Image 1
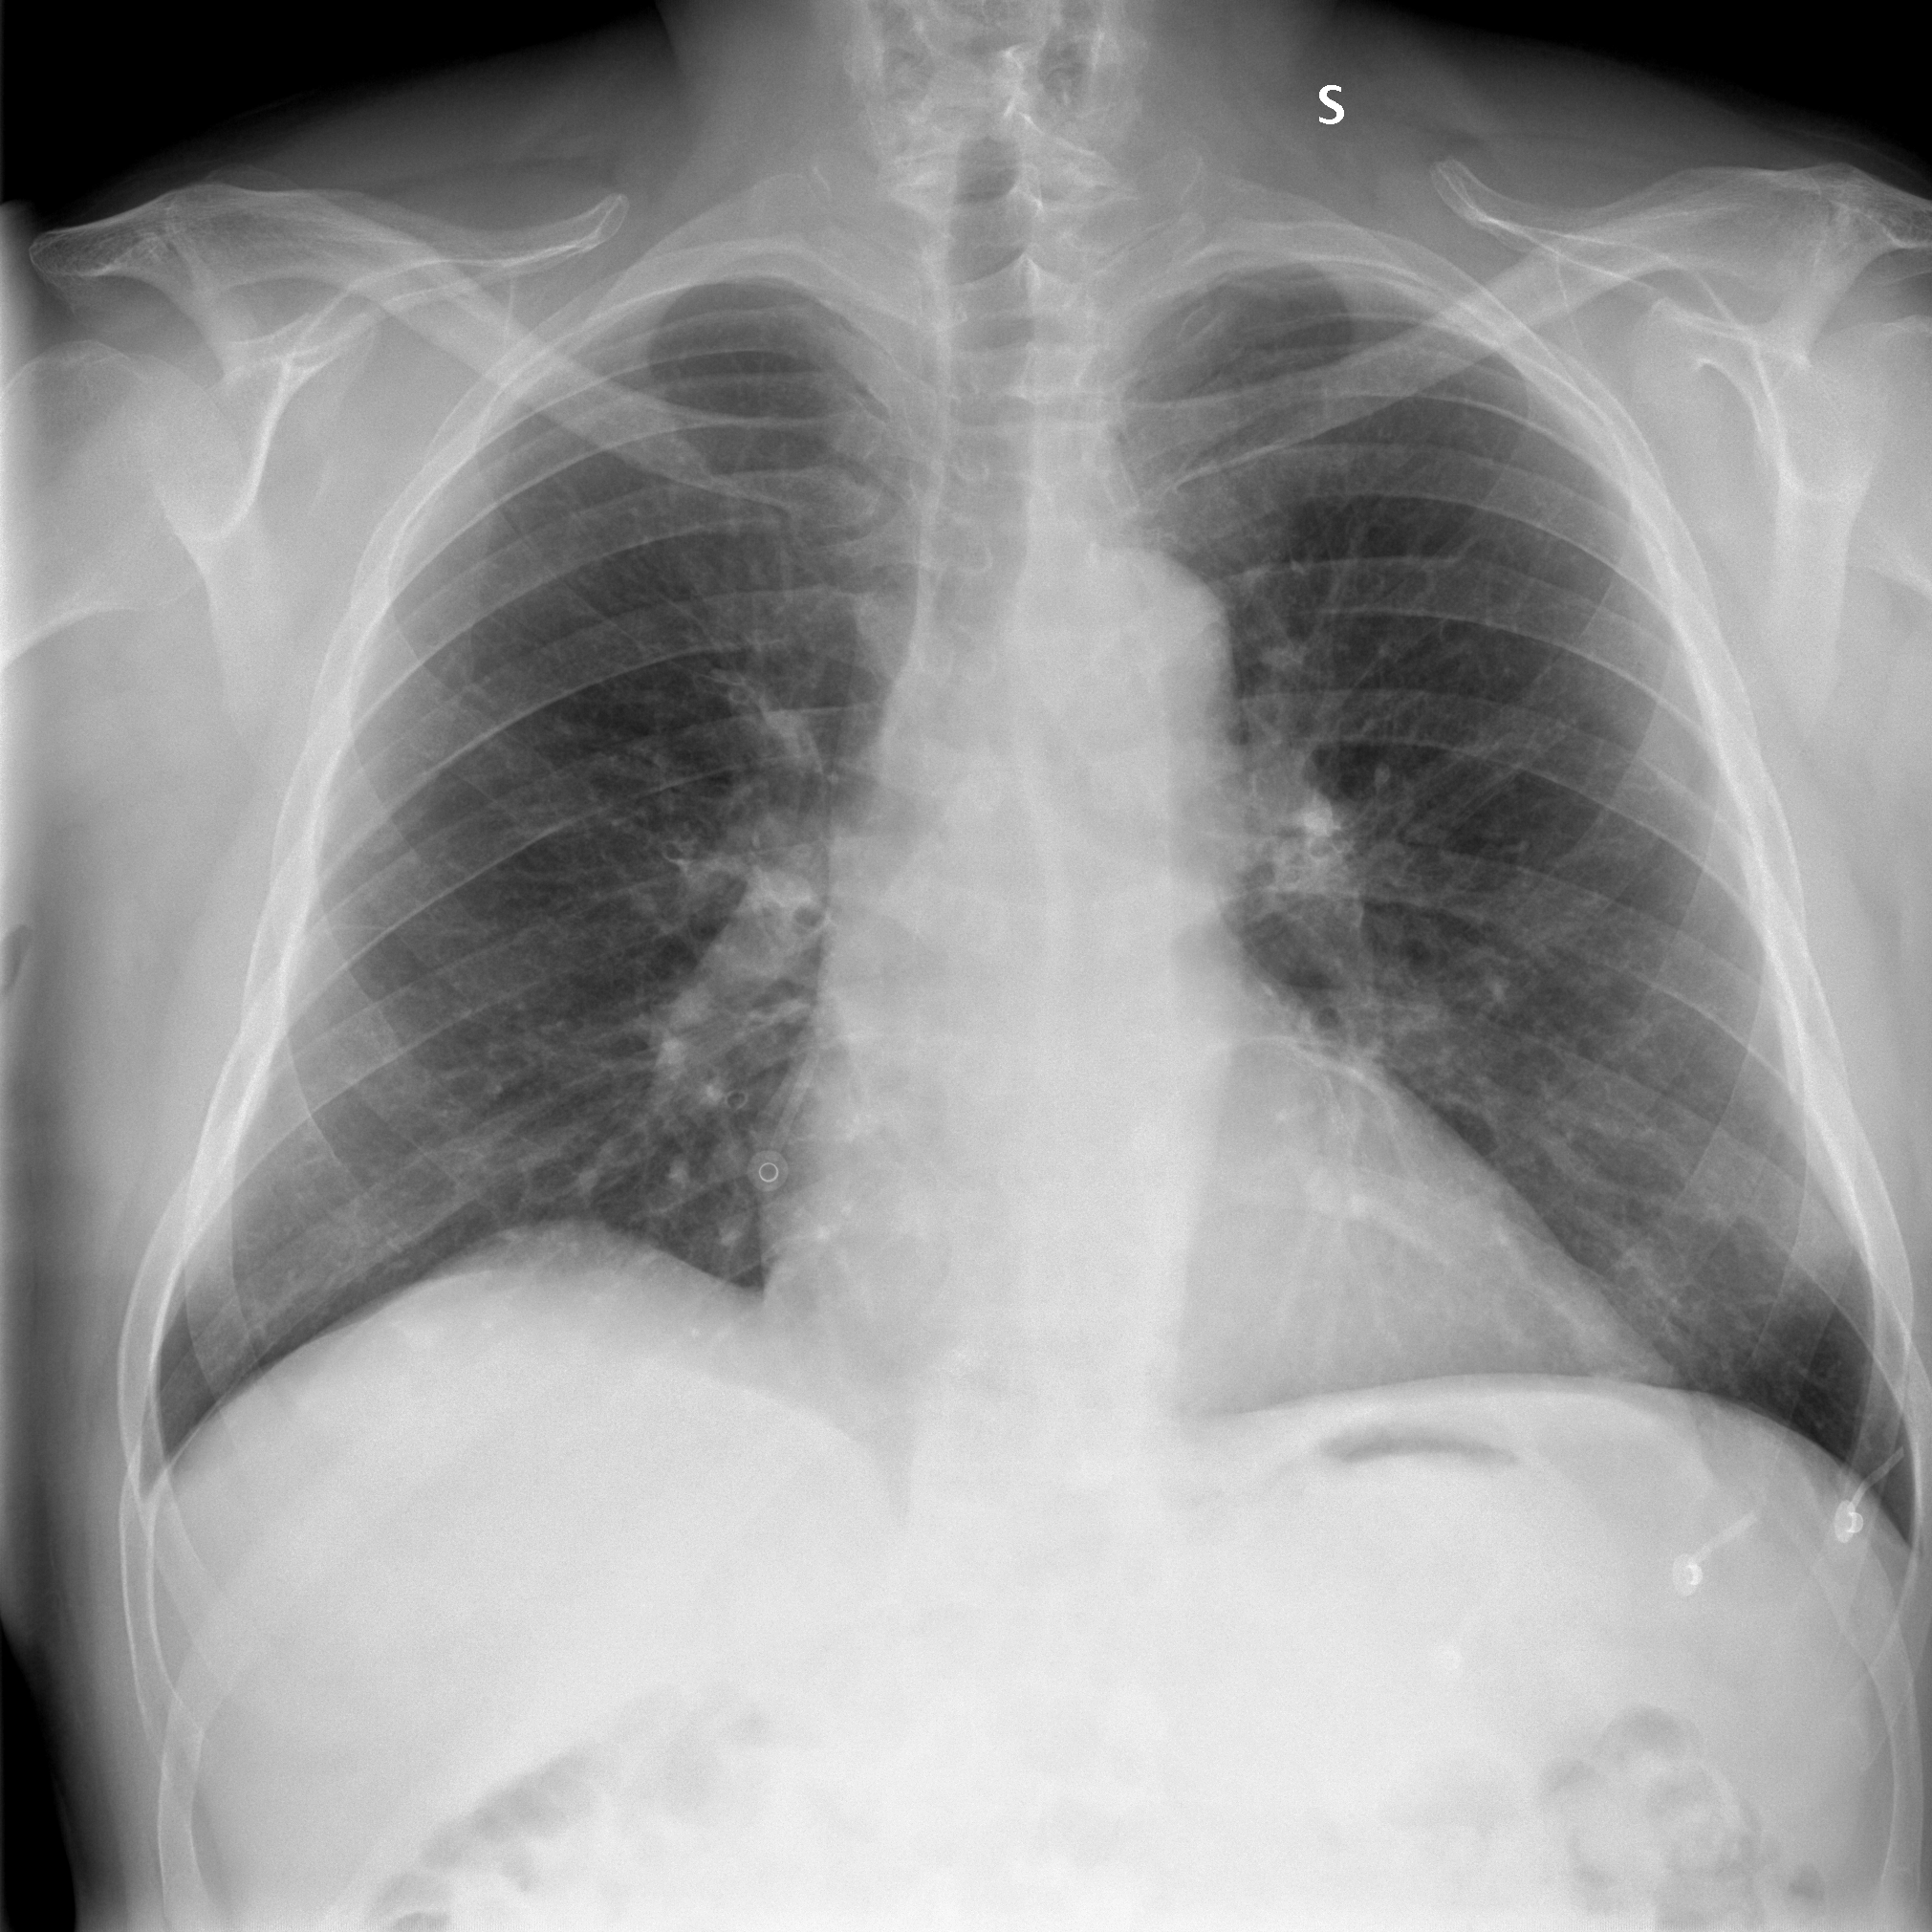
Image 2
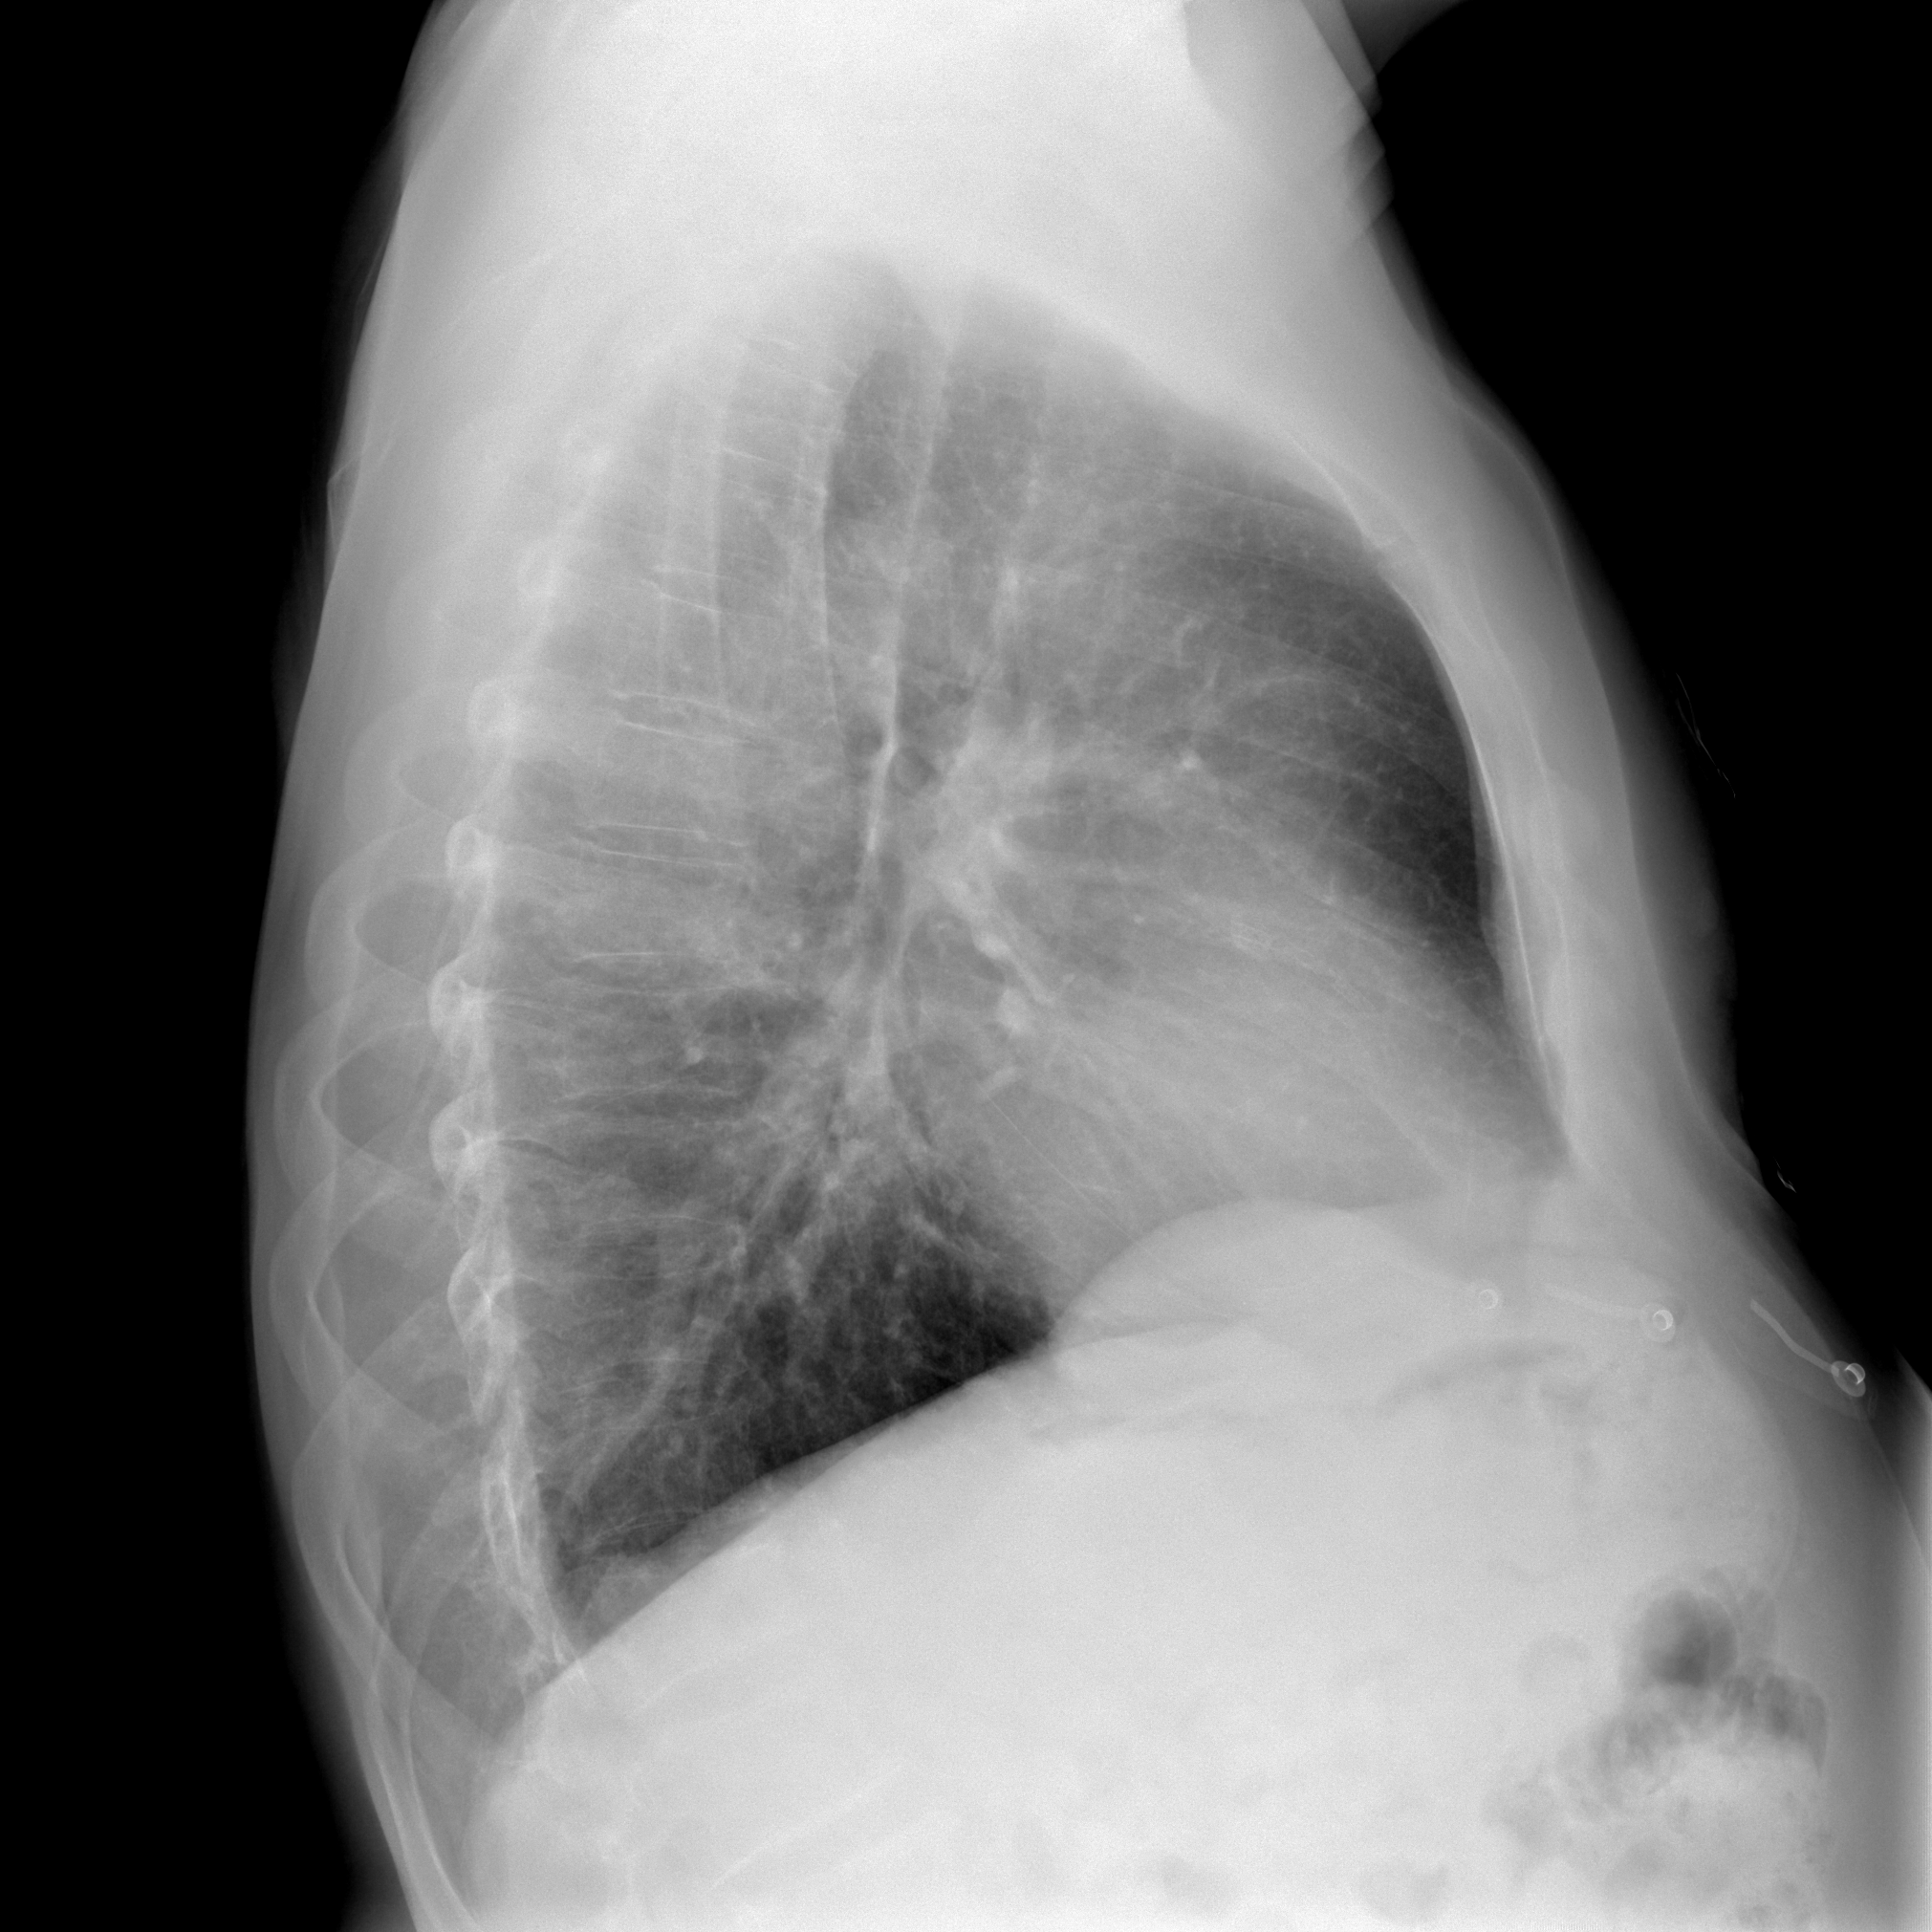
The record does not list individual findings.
Chest radiographs from one examination: PA (Image 1), lateral (Image 2).
A nasopharyngeal swab did not detect SARS-CoV-2 in this patient.
No apparent lung pathology was recorded.